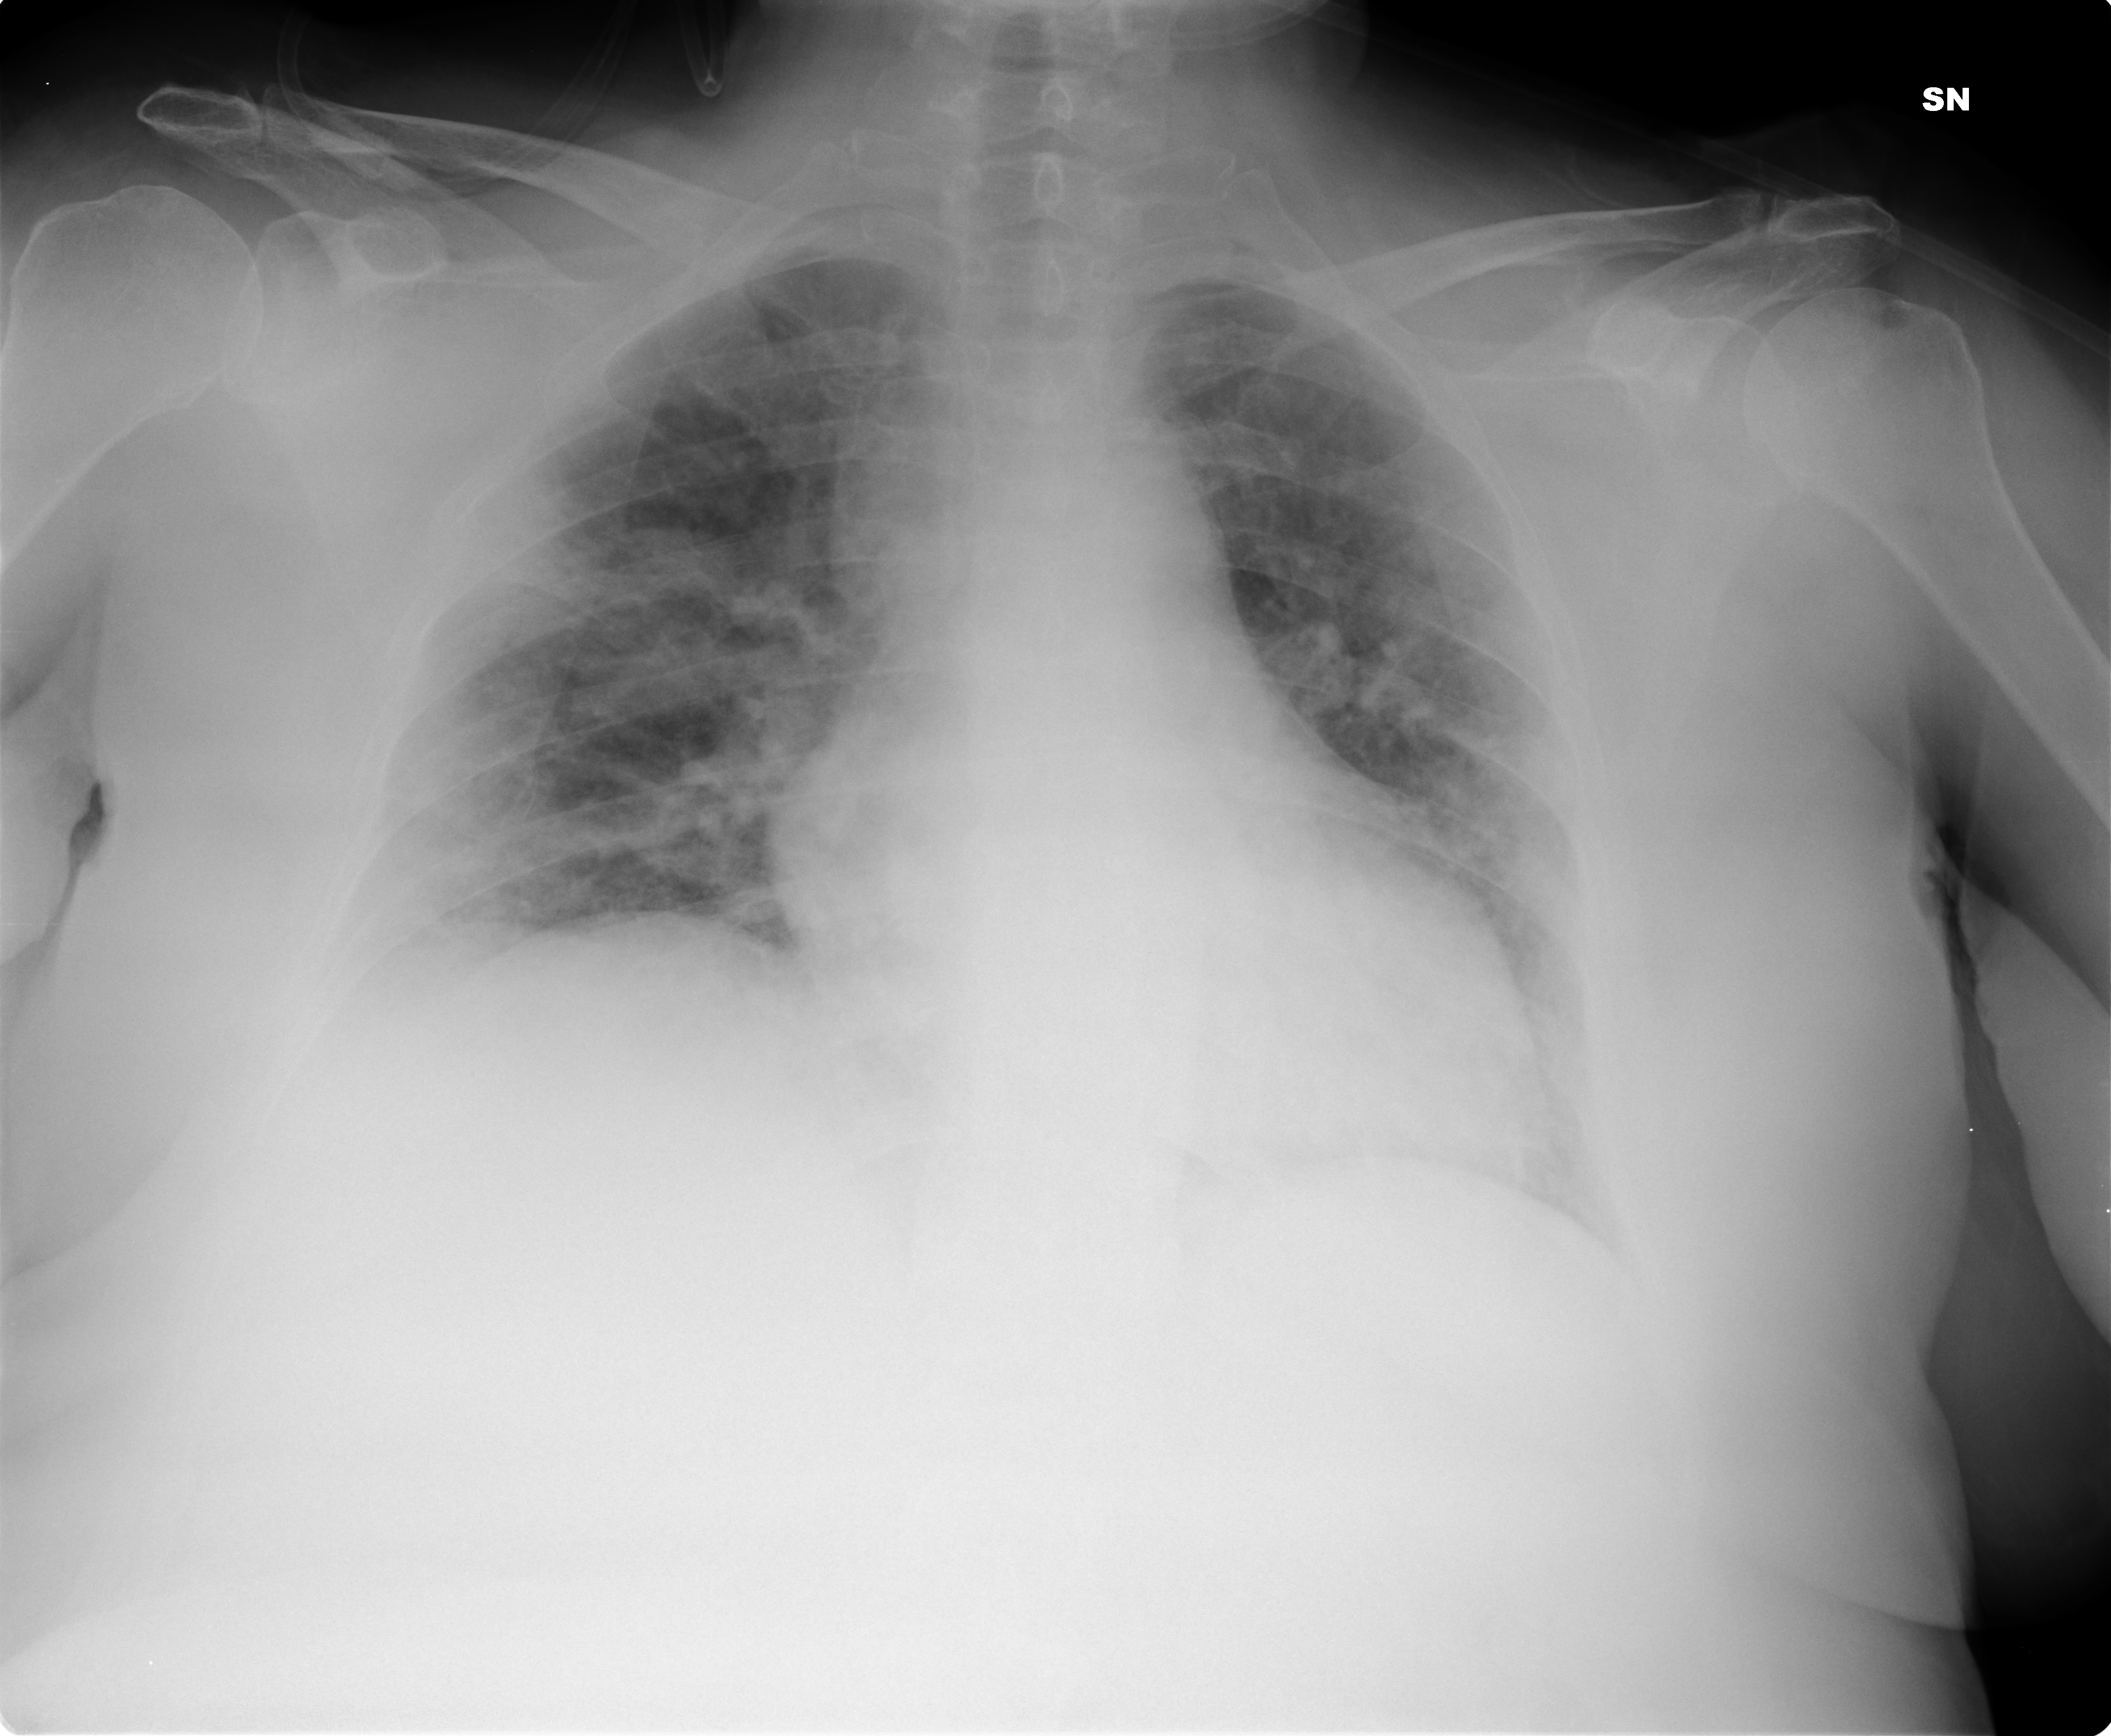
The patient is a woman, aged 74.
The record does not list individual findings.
Chest X-ray (CXR).
LABORATORY (SARS-CoV-2, nasopharyngeal swab):
Positive.
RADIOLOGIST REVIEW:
Radiological finding recorded.